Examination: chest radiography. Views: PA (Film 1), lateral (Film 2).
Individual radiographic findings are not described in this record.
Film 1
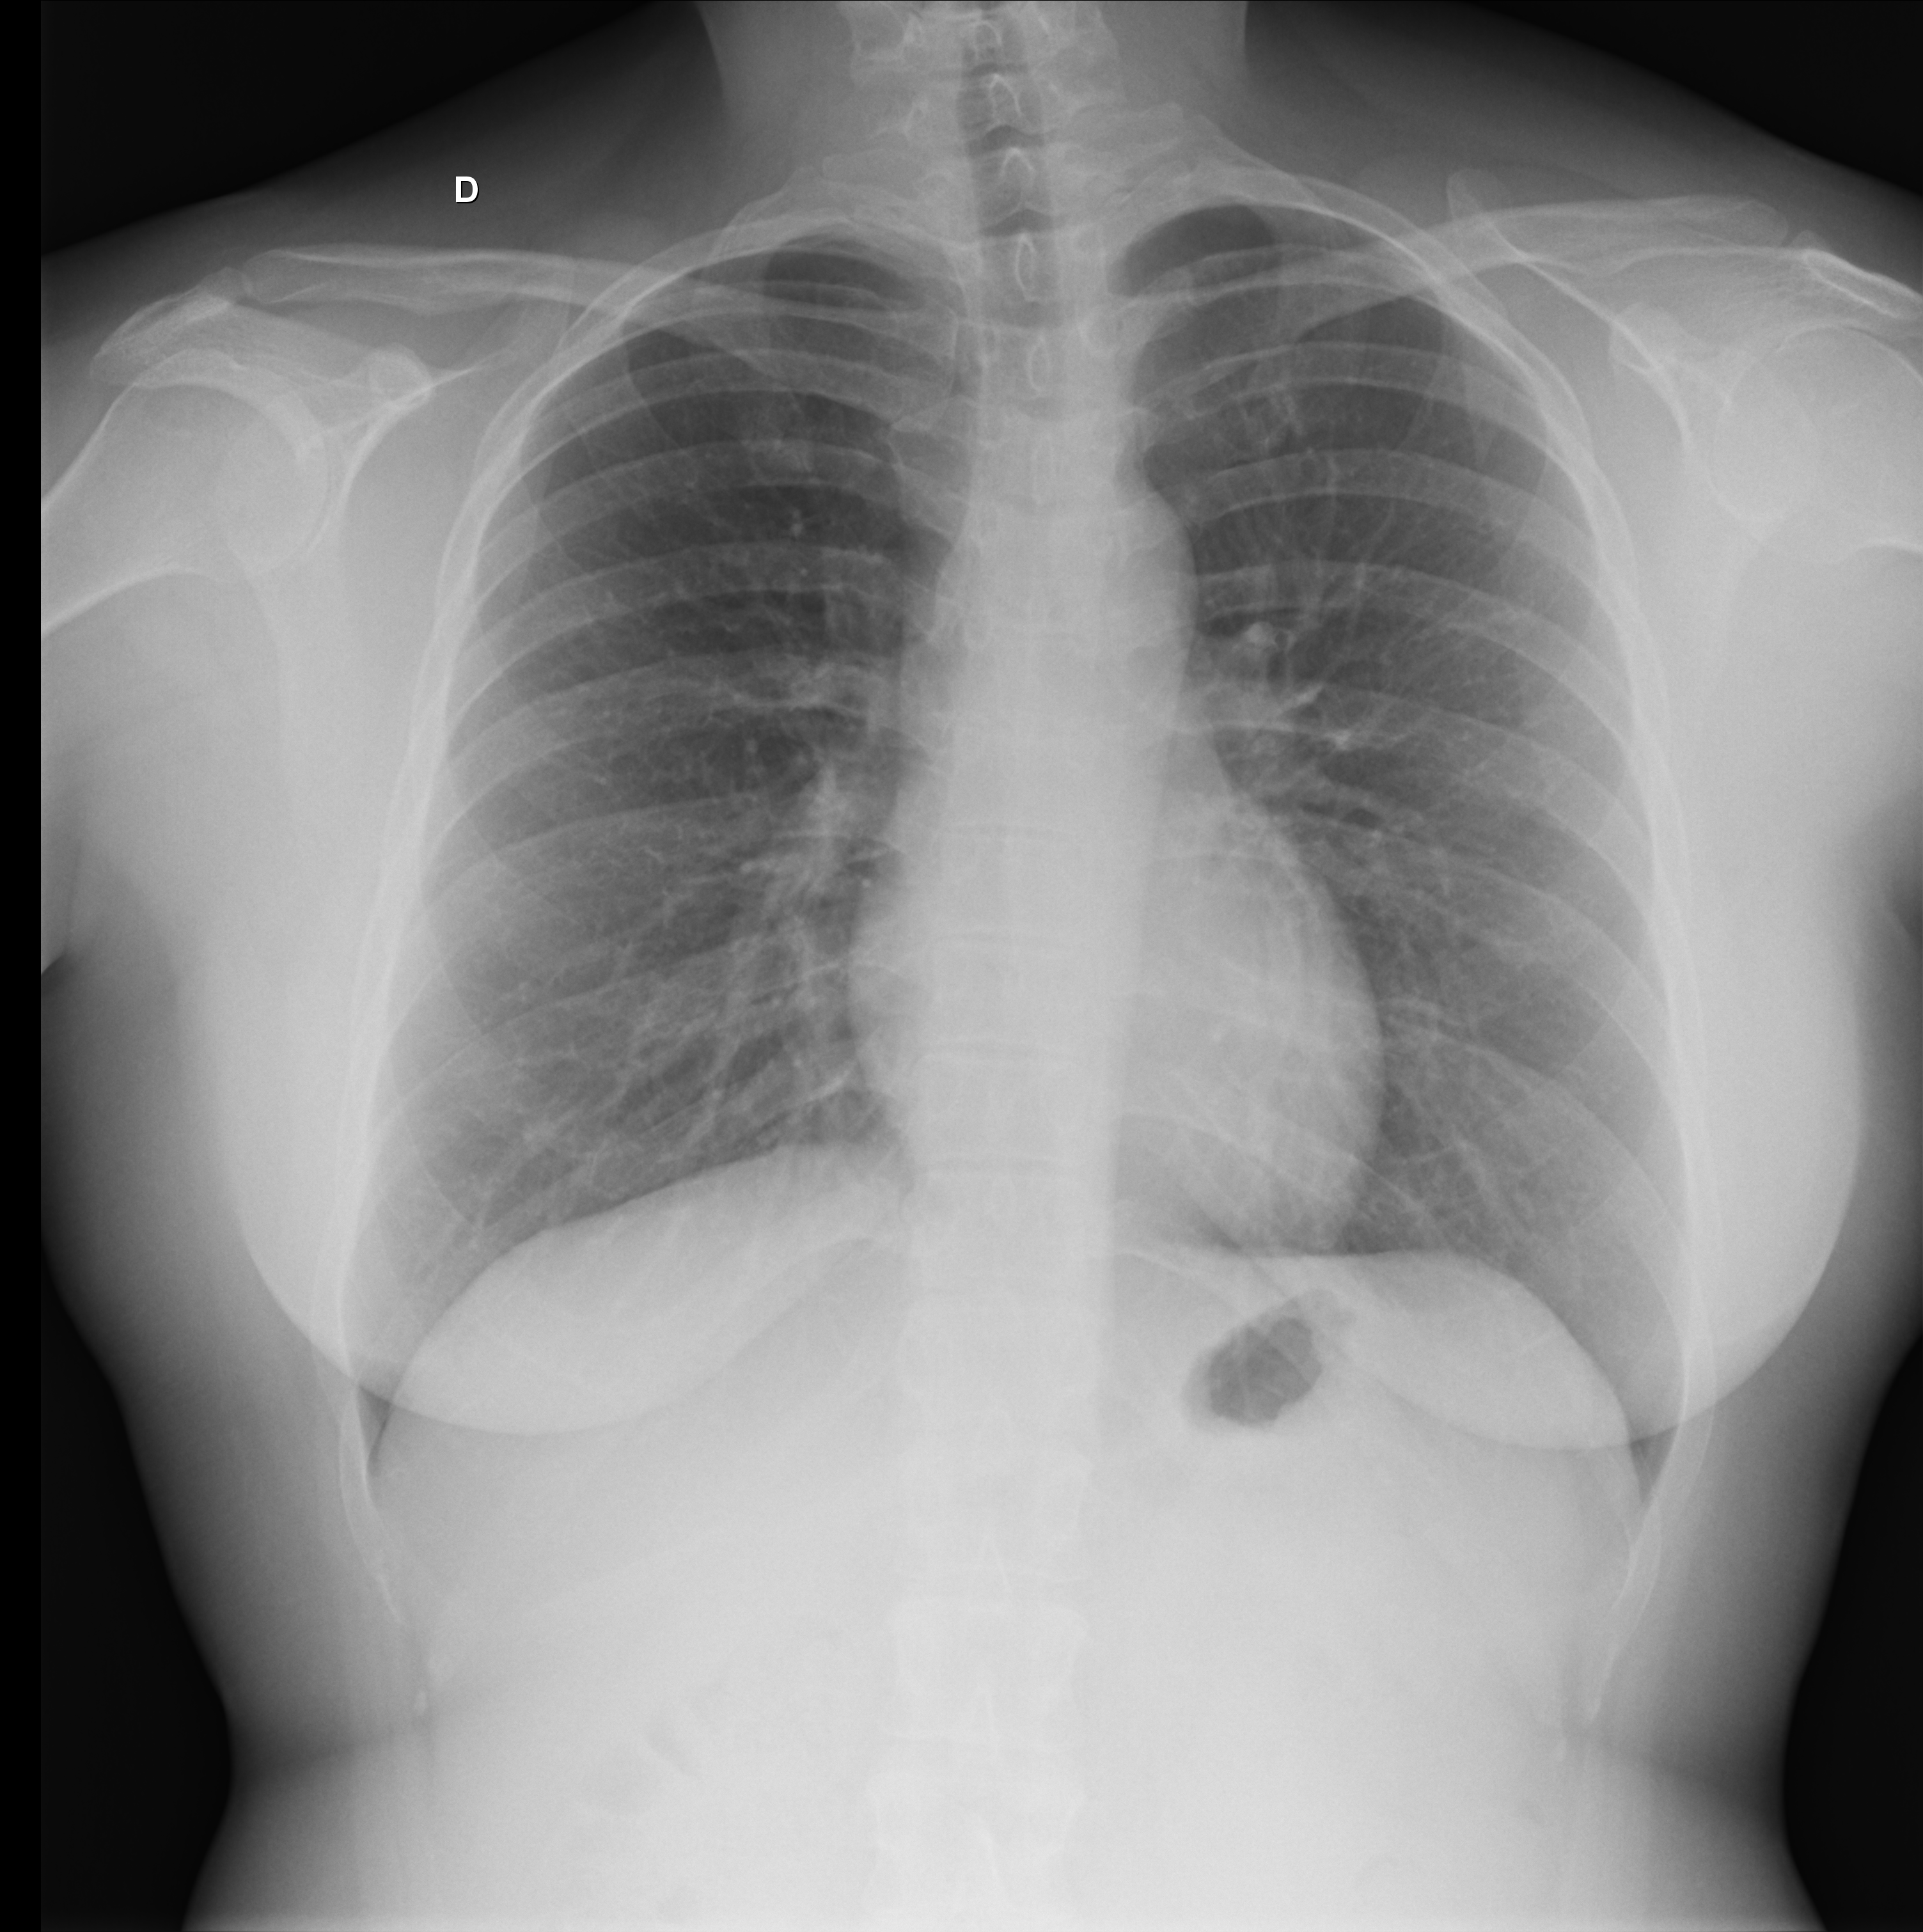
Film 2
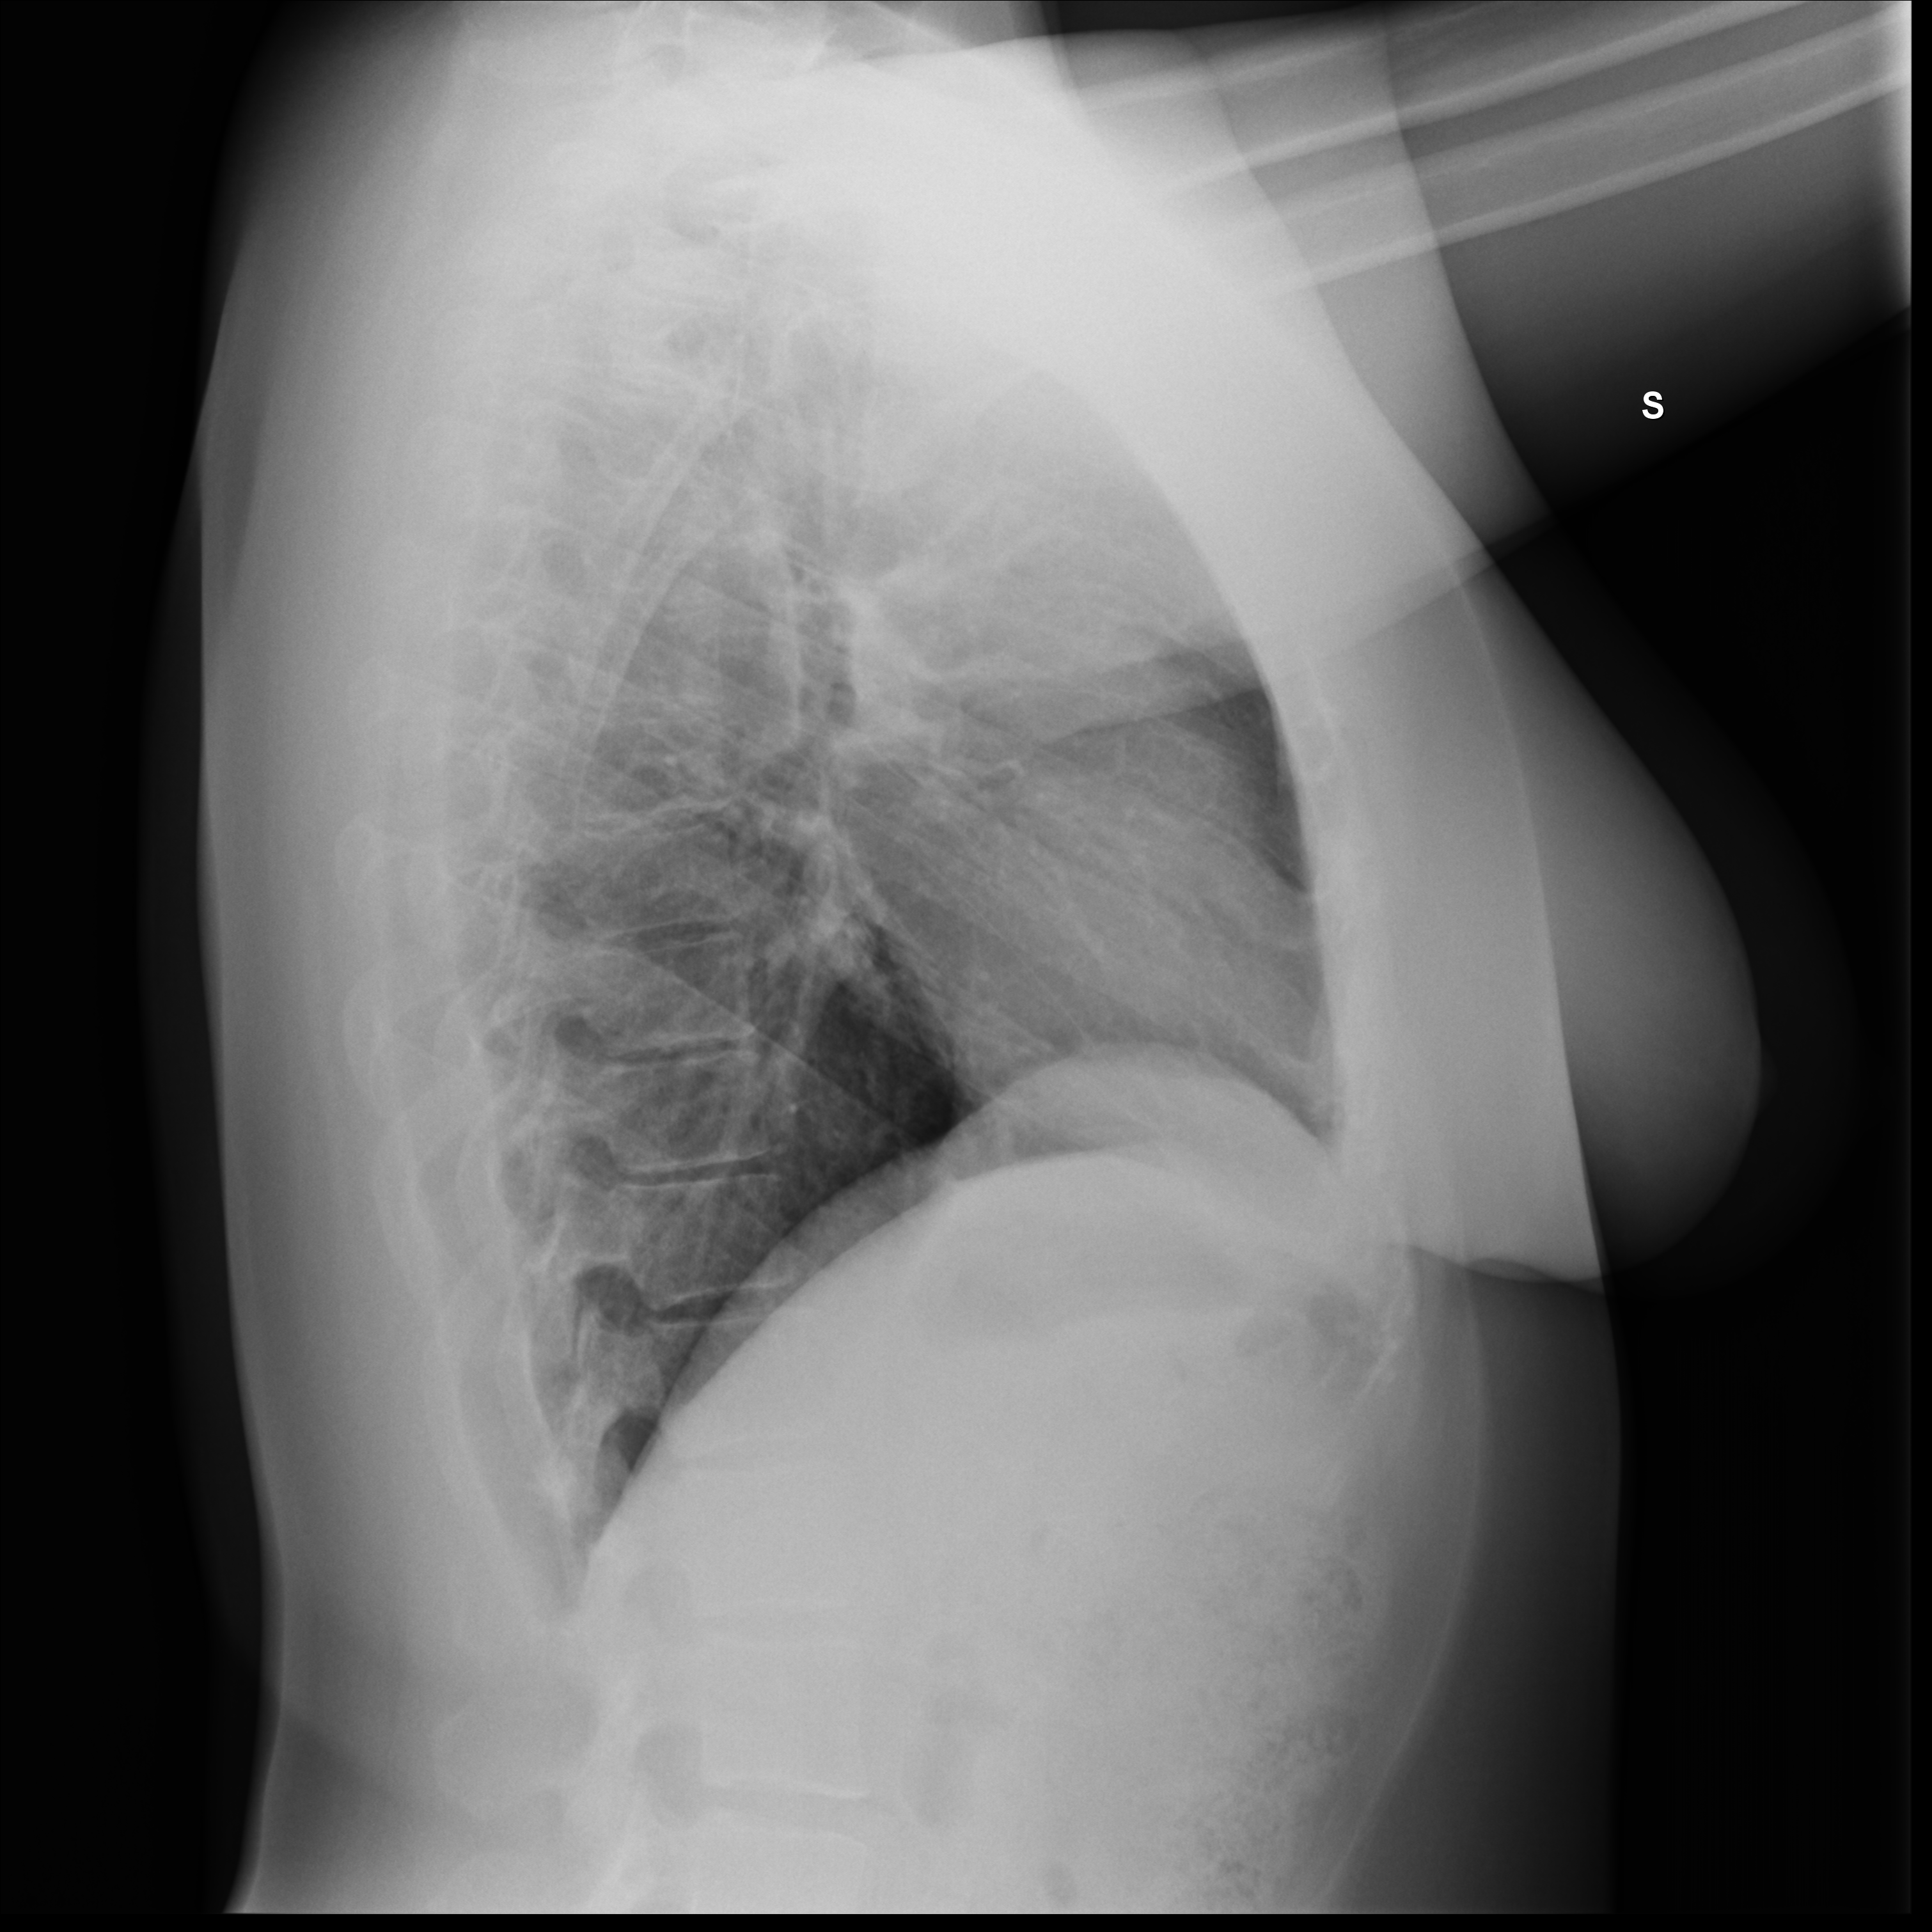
A nasopharyngeal swab did not detect SARS-CoV-2 in this patient.
The examination was labelled as showing no apparent lung abnormality.